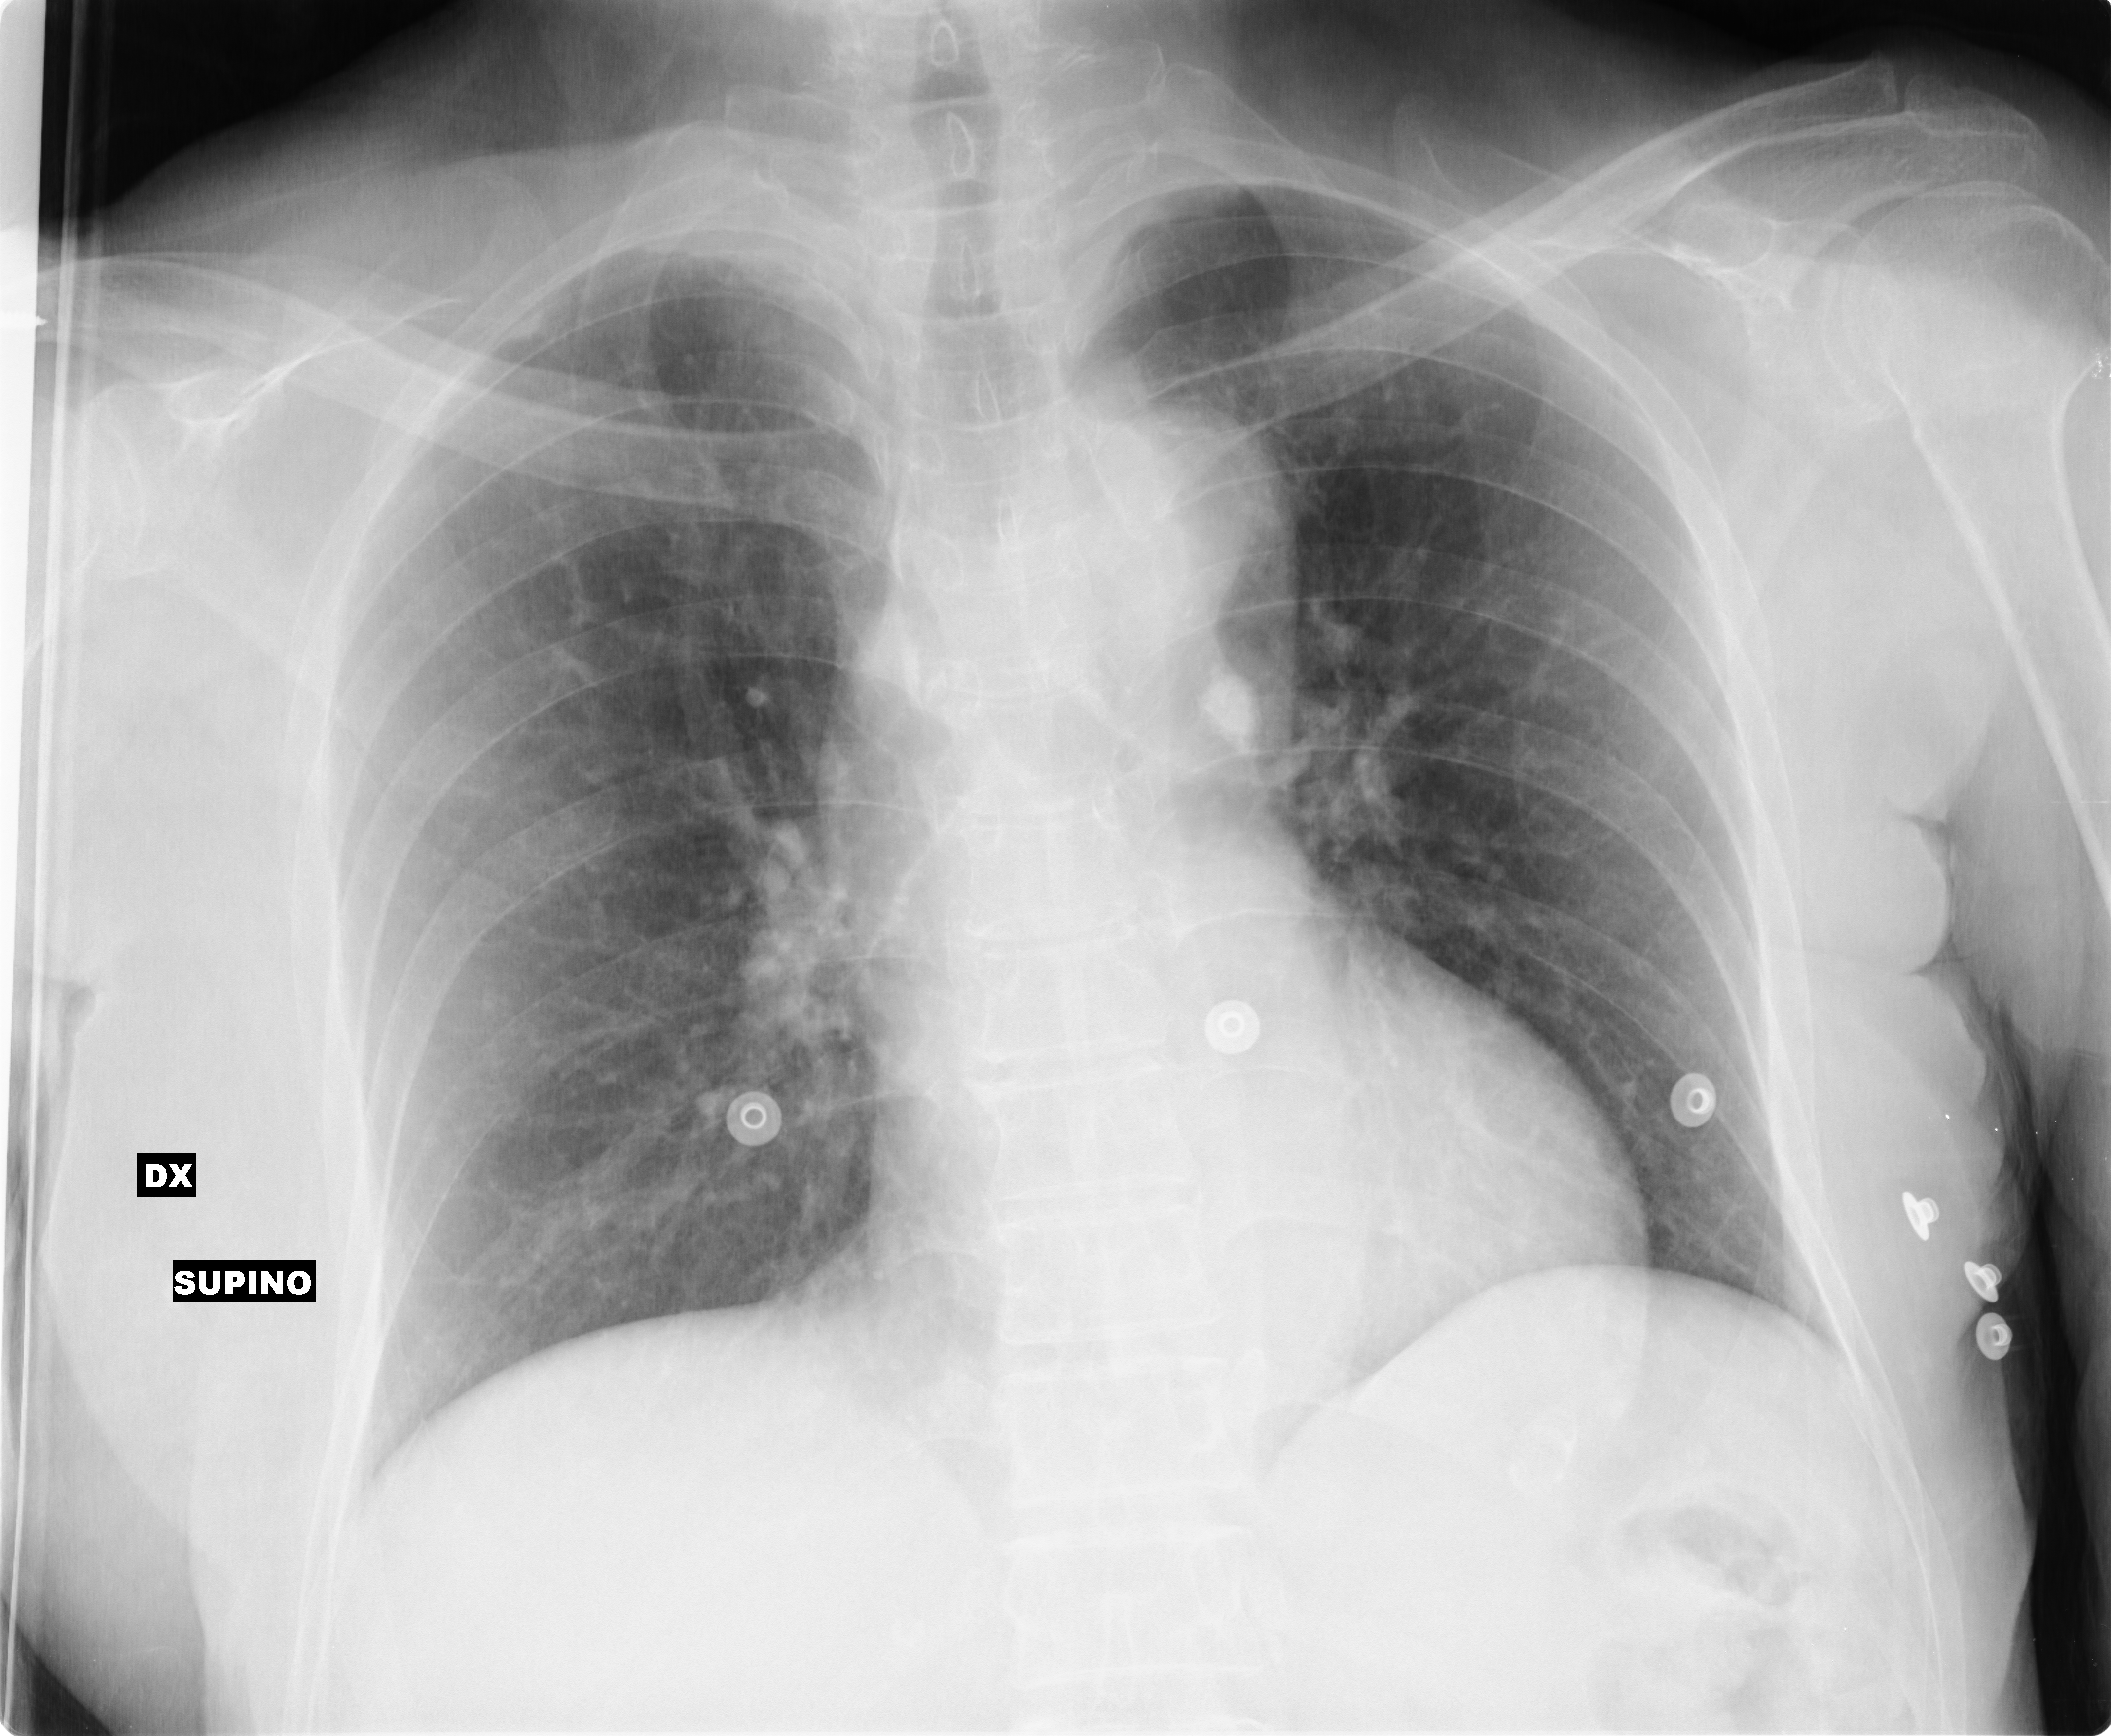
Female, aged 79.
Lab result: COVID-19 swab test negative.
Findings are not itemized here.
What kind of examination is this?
Radiograph of the thorax.
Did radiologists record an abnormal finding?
No. Radiologists classed the examination as showing no apparent lung pathology.